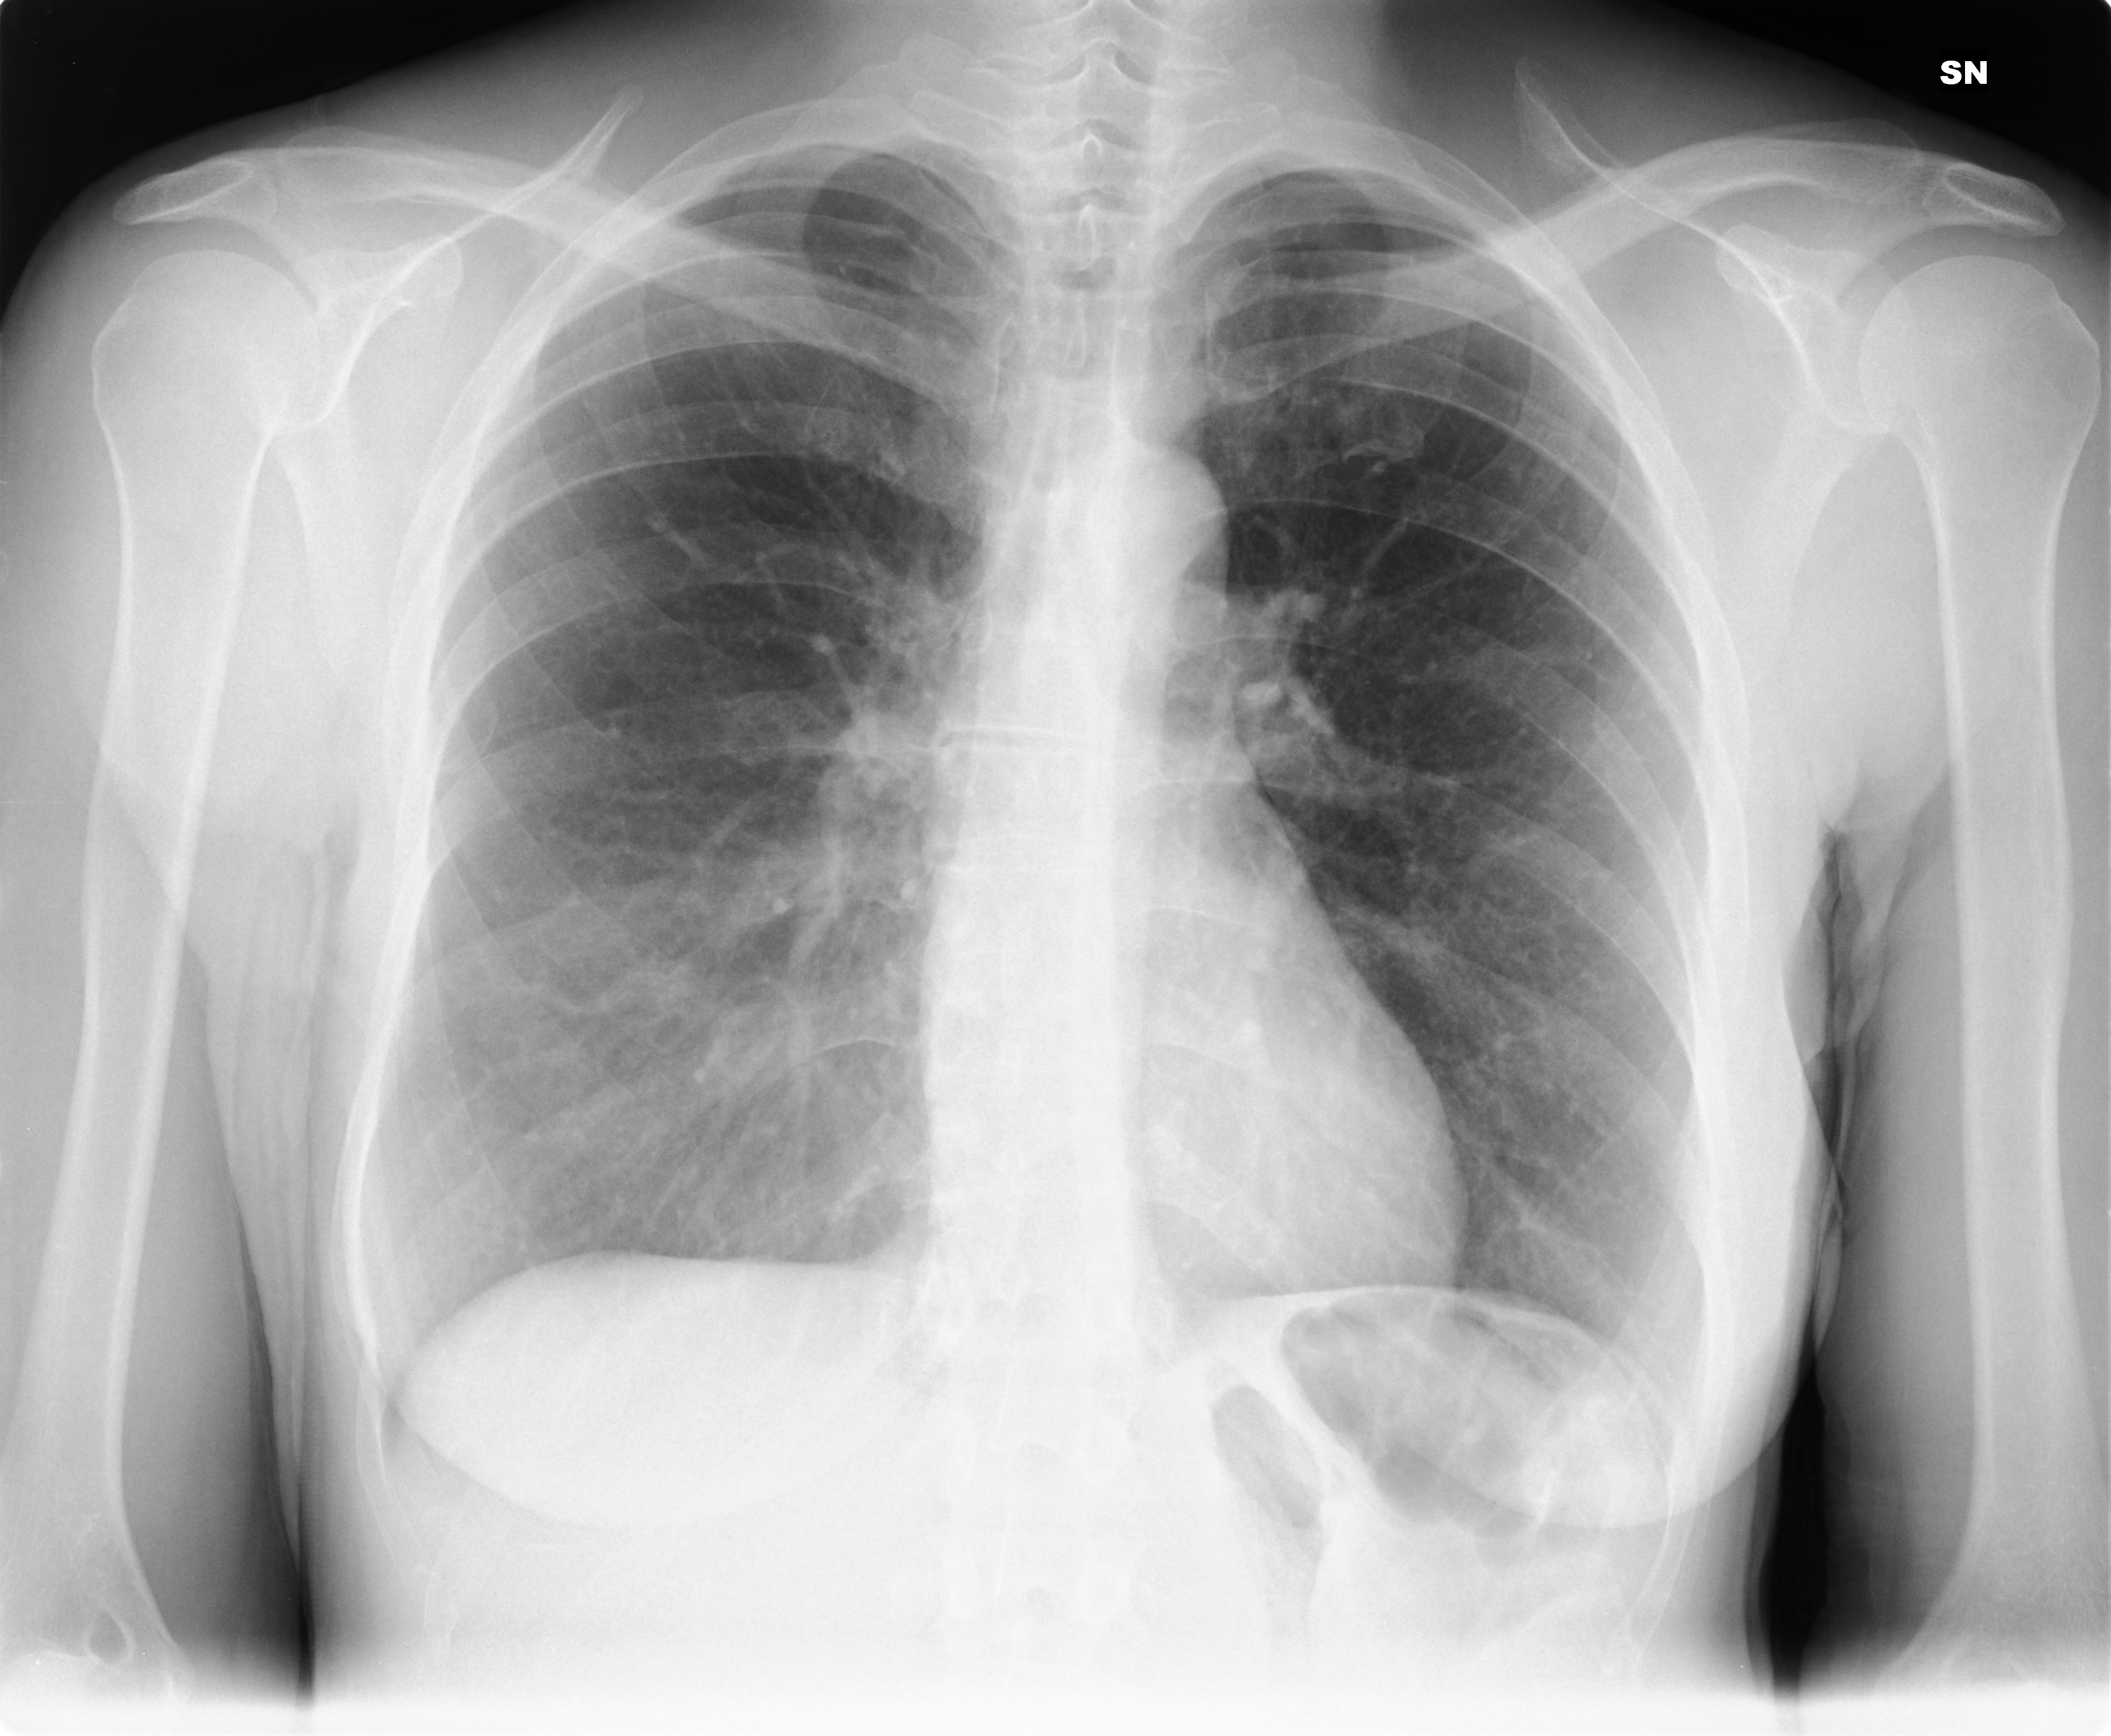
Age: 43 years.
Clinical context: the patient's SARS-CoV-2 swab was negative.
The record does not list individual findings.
Examination: chest radiograph
Sex: female
Radiologist review: no apparent lung pathology